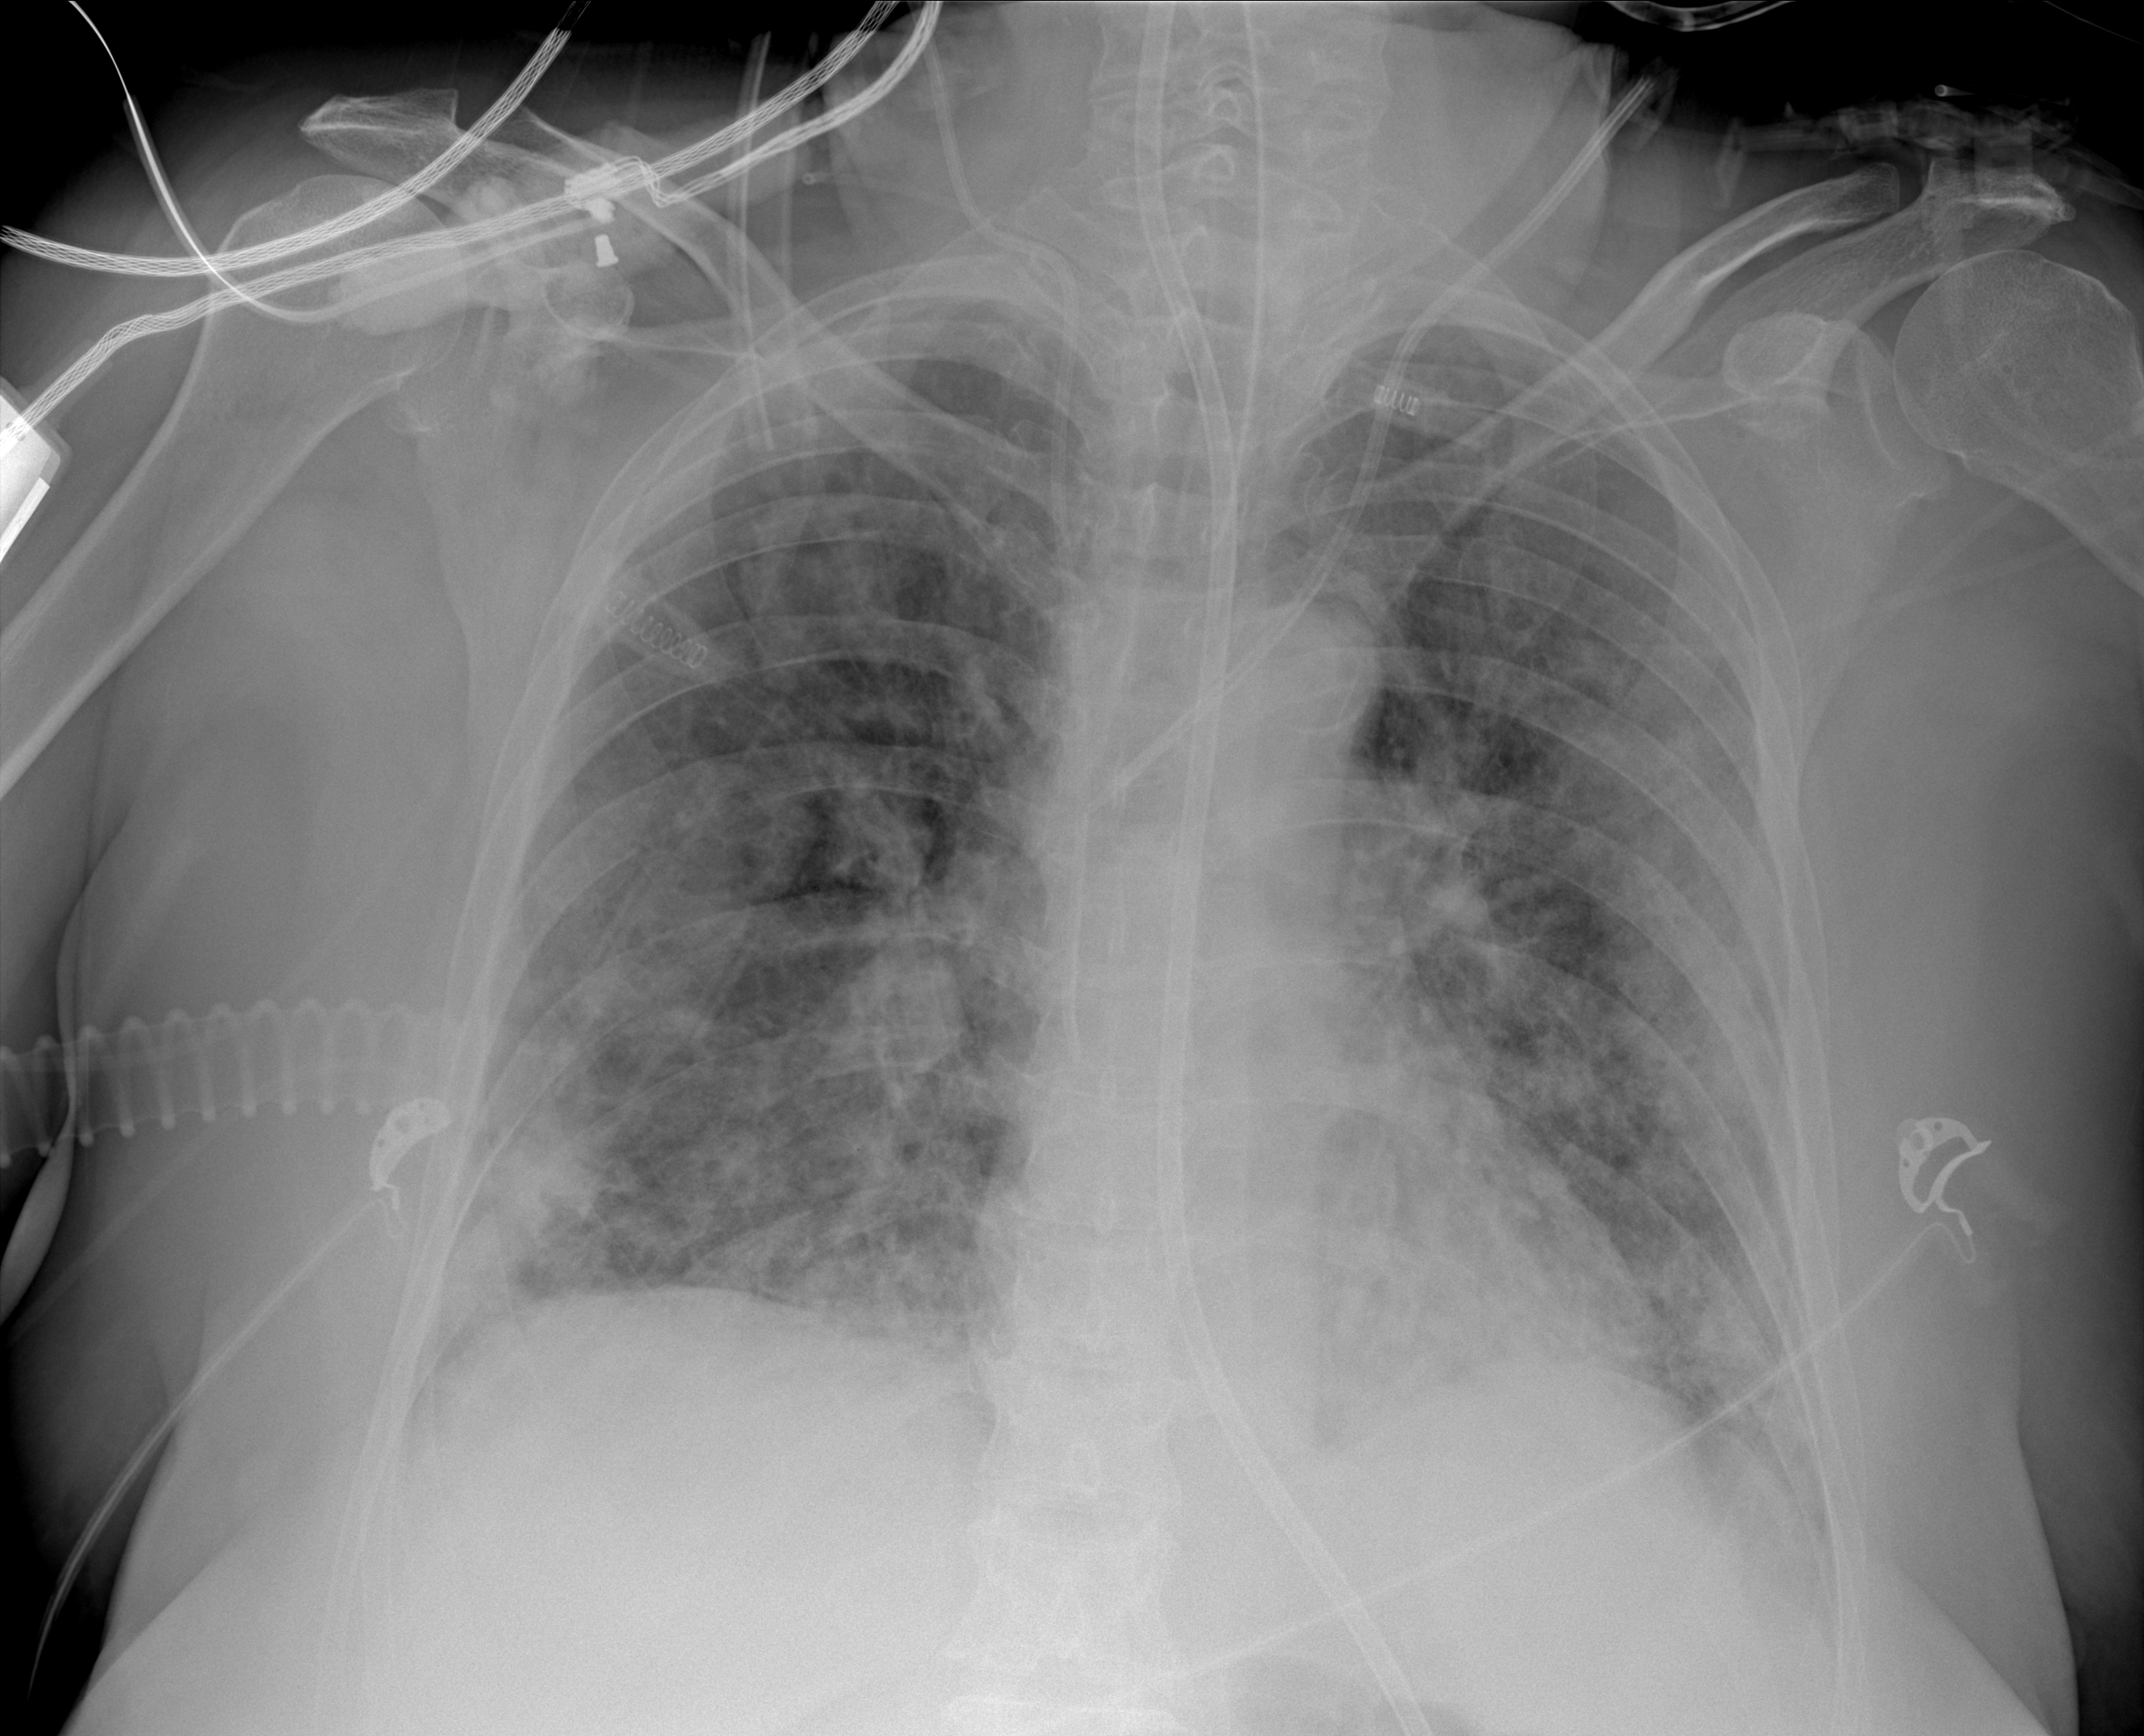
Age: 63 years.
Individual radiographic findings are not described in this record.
{"study": "CXR", "view": "AP", "patient_sex": "female", "sars_cov_2_swab": "positive", "radiologist_label": "abnormal (finding recorded)"}